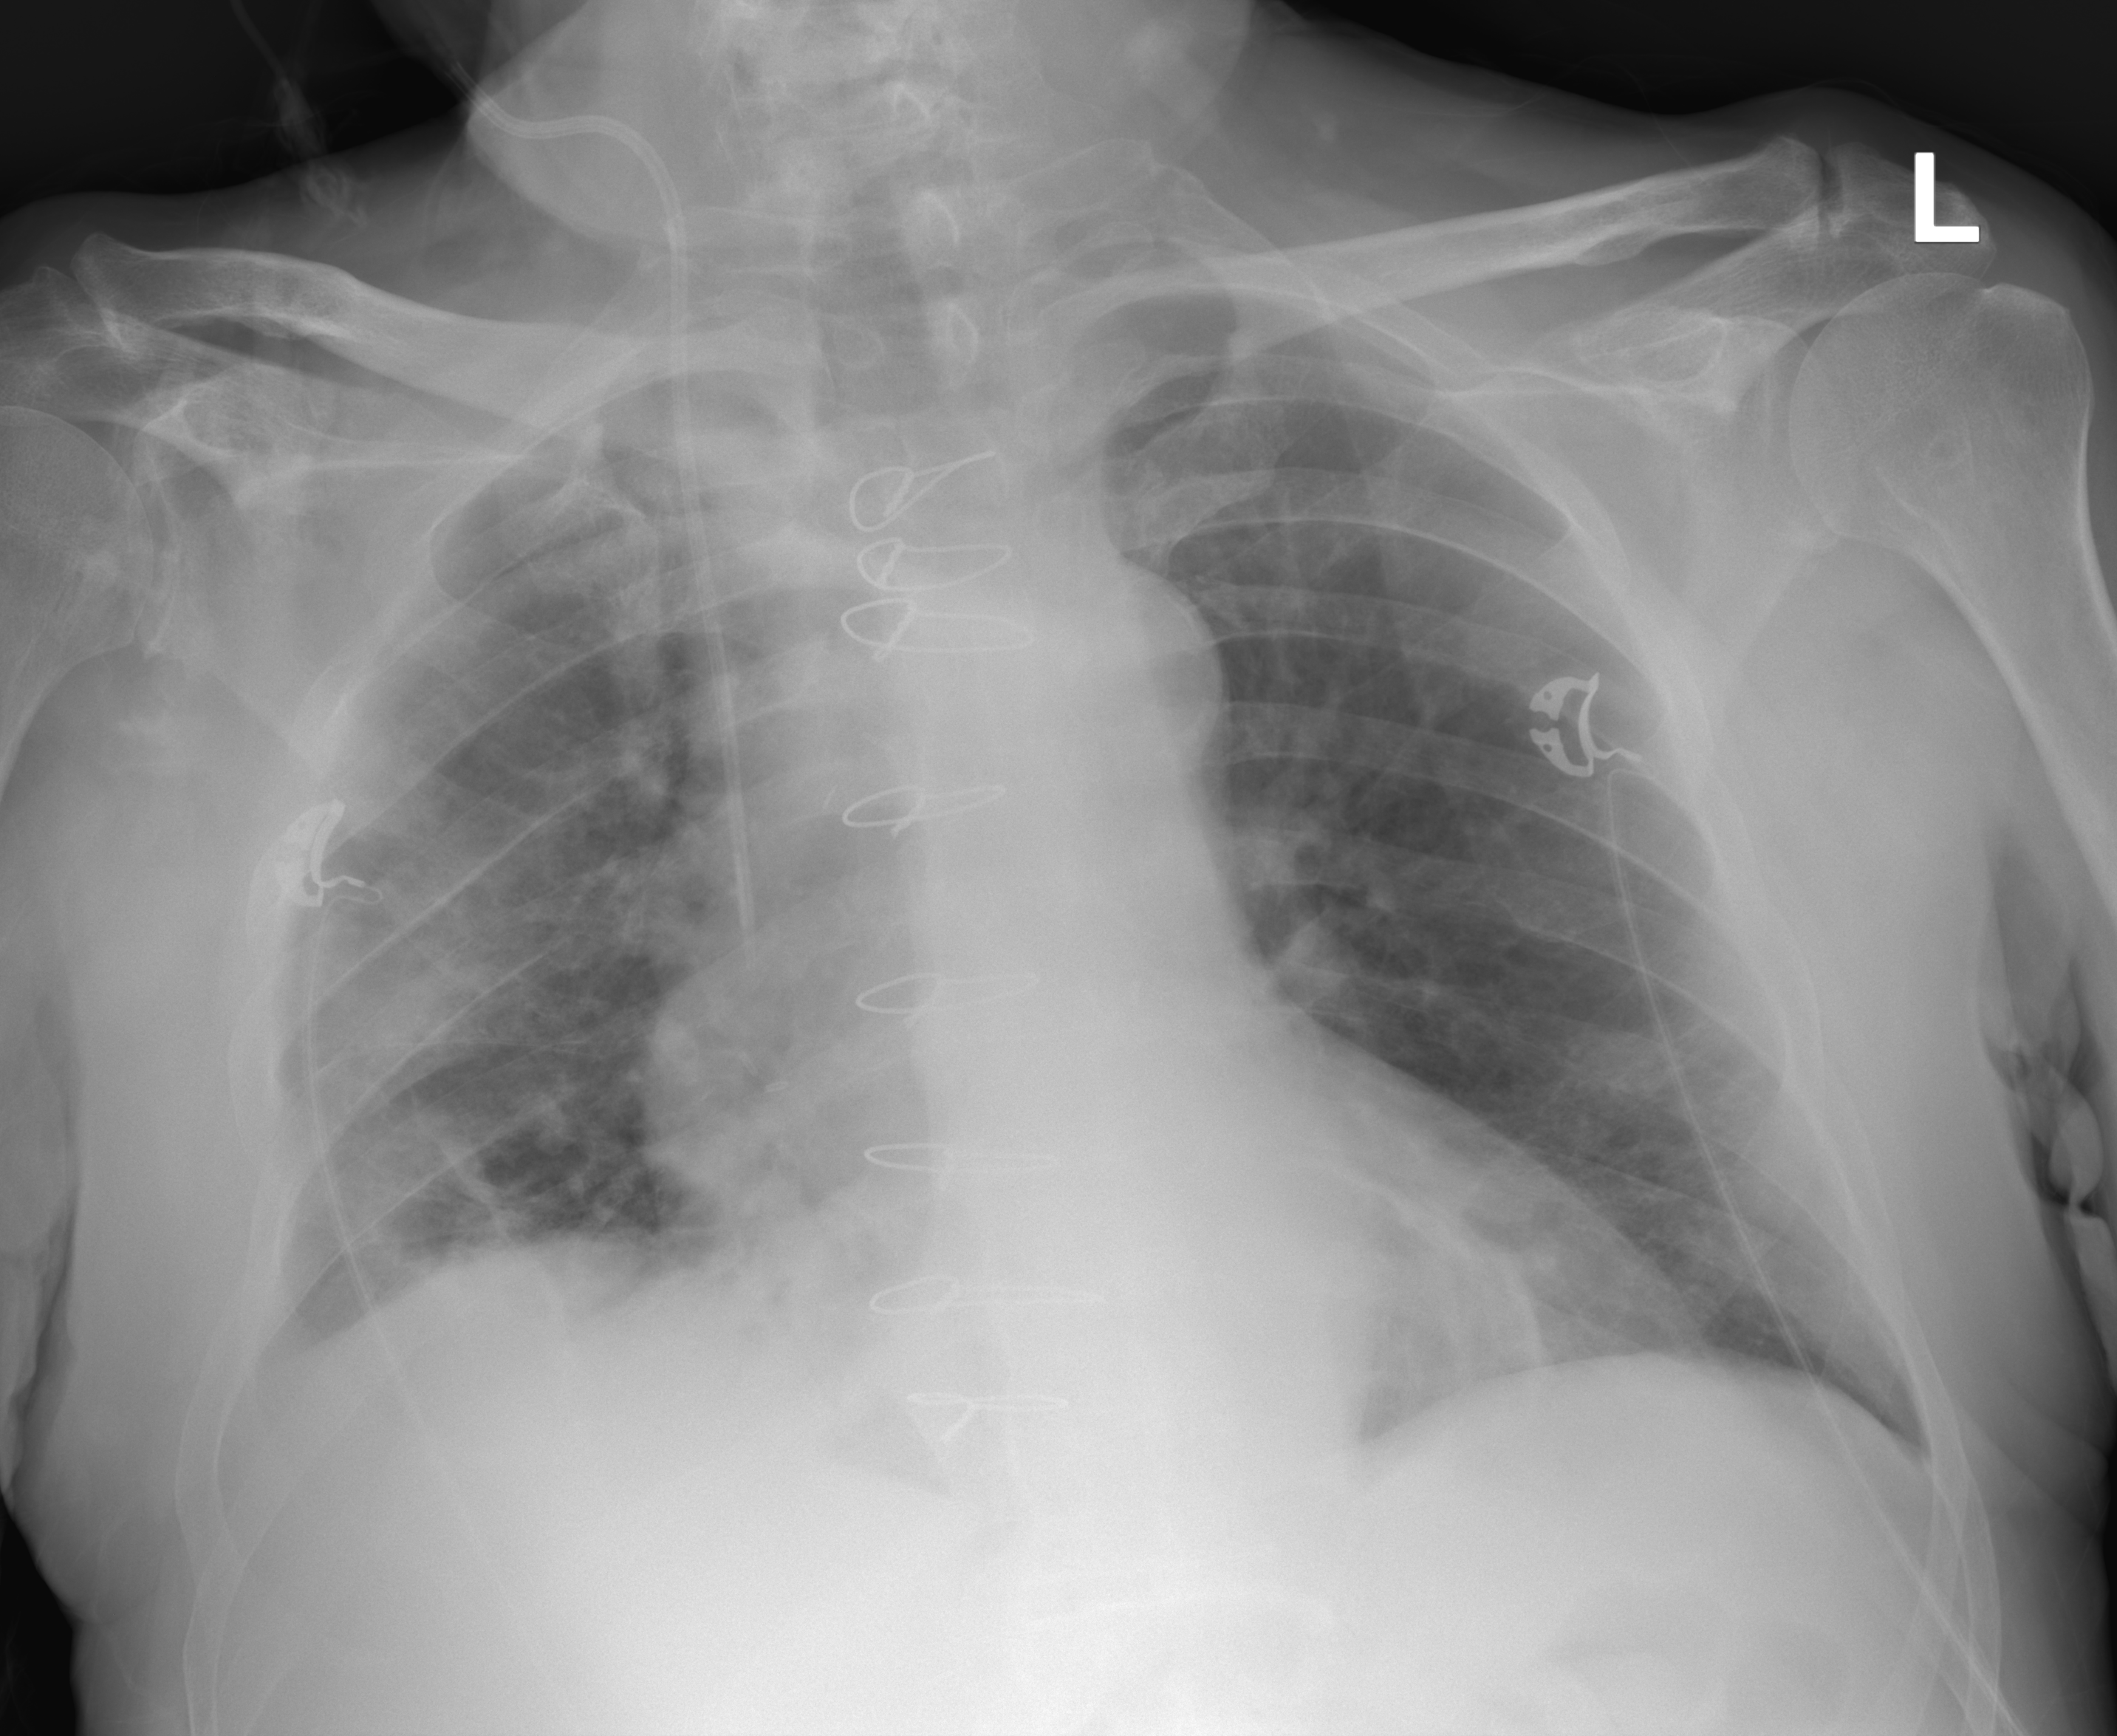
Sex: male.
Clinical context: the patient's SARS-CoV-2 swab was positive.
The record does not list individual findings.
Radiograph of the thorax, anteroposterior (AP) projection.
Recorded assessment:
Abnormal finding present.